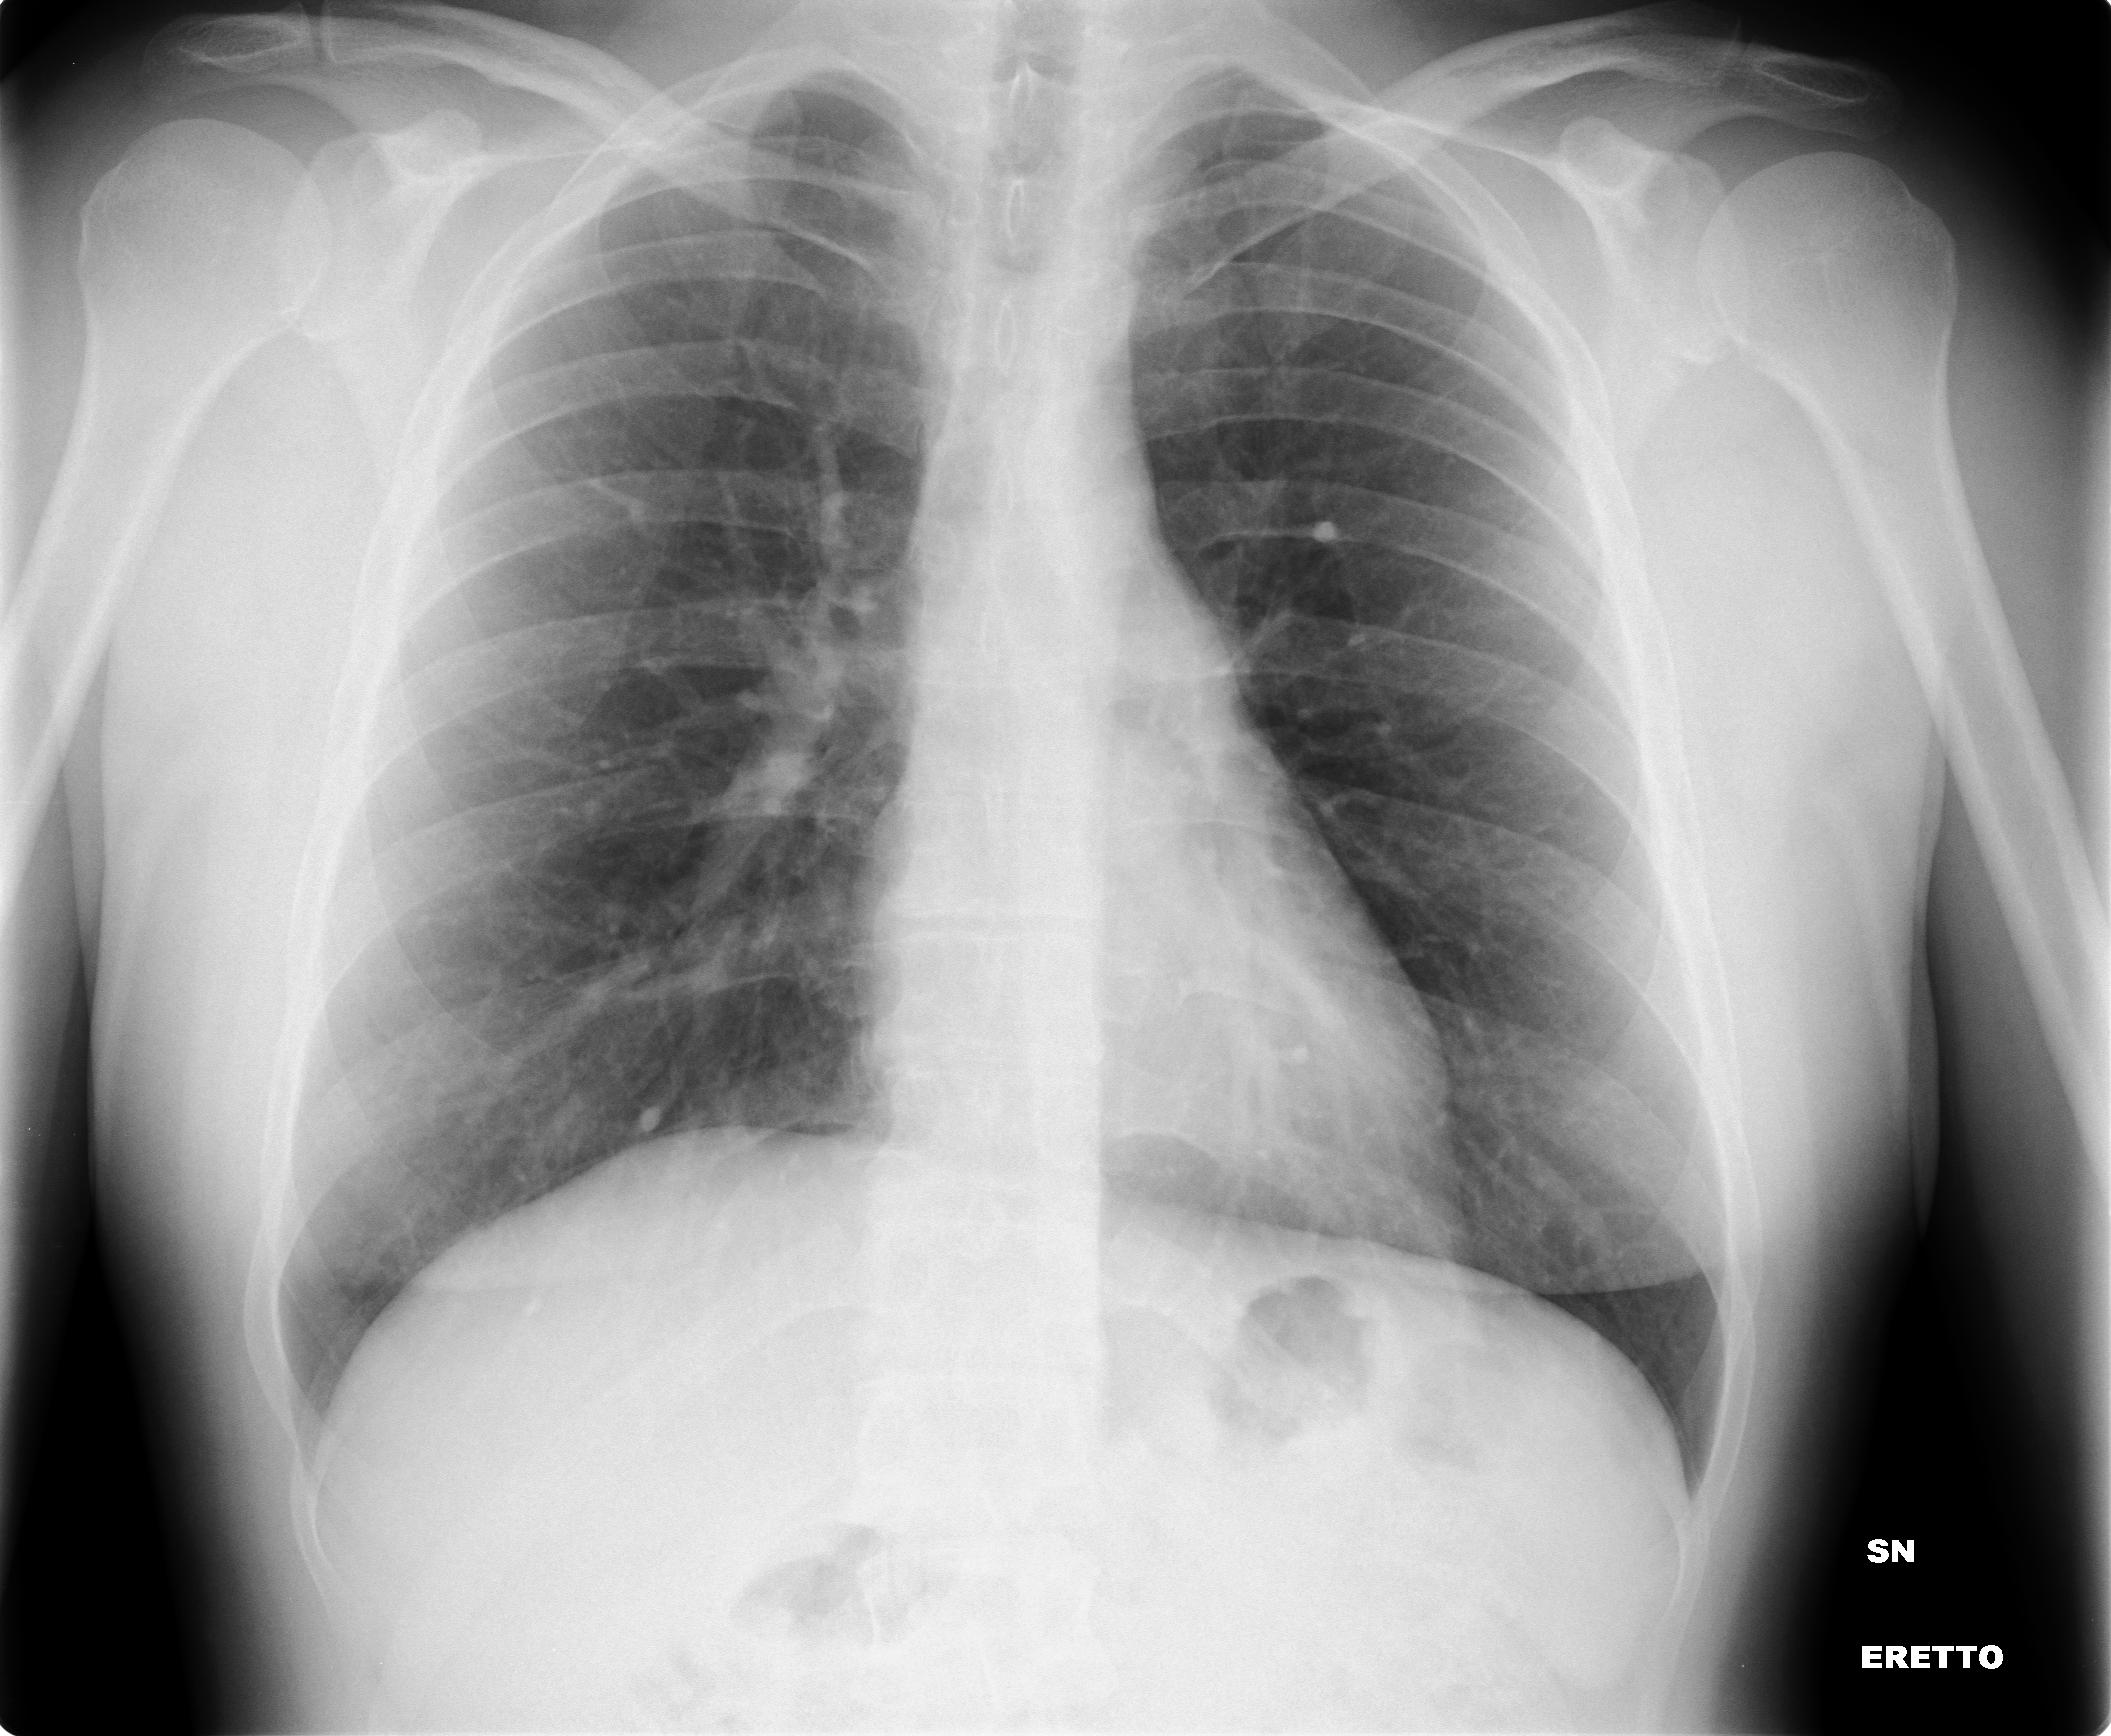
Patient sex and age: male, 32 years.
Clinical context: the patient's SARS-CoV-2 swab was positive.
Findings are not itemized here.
This is a radiograph of the chest.
Review by radiologists found no apparent lung pathology.